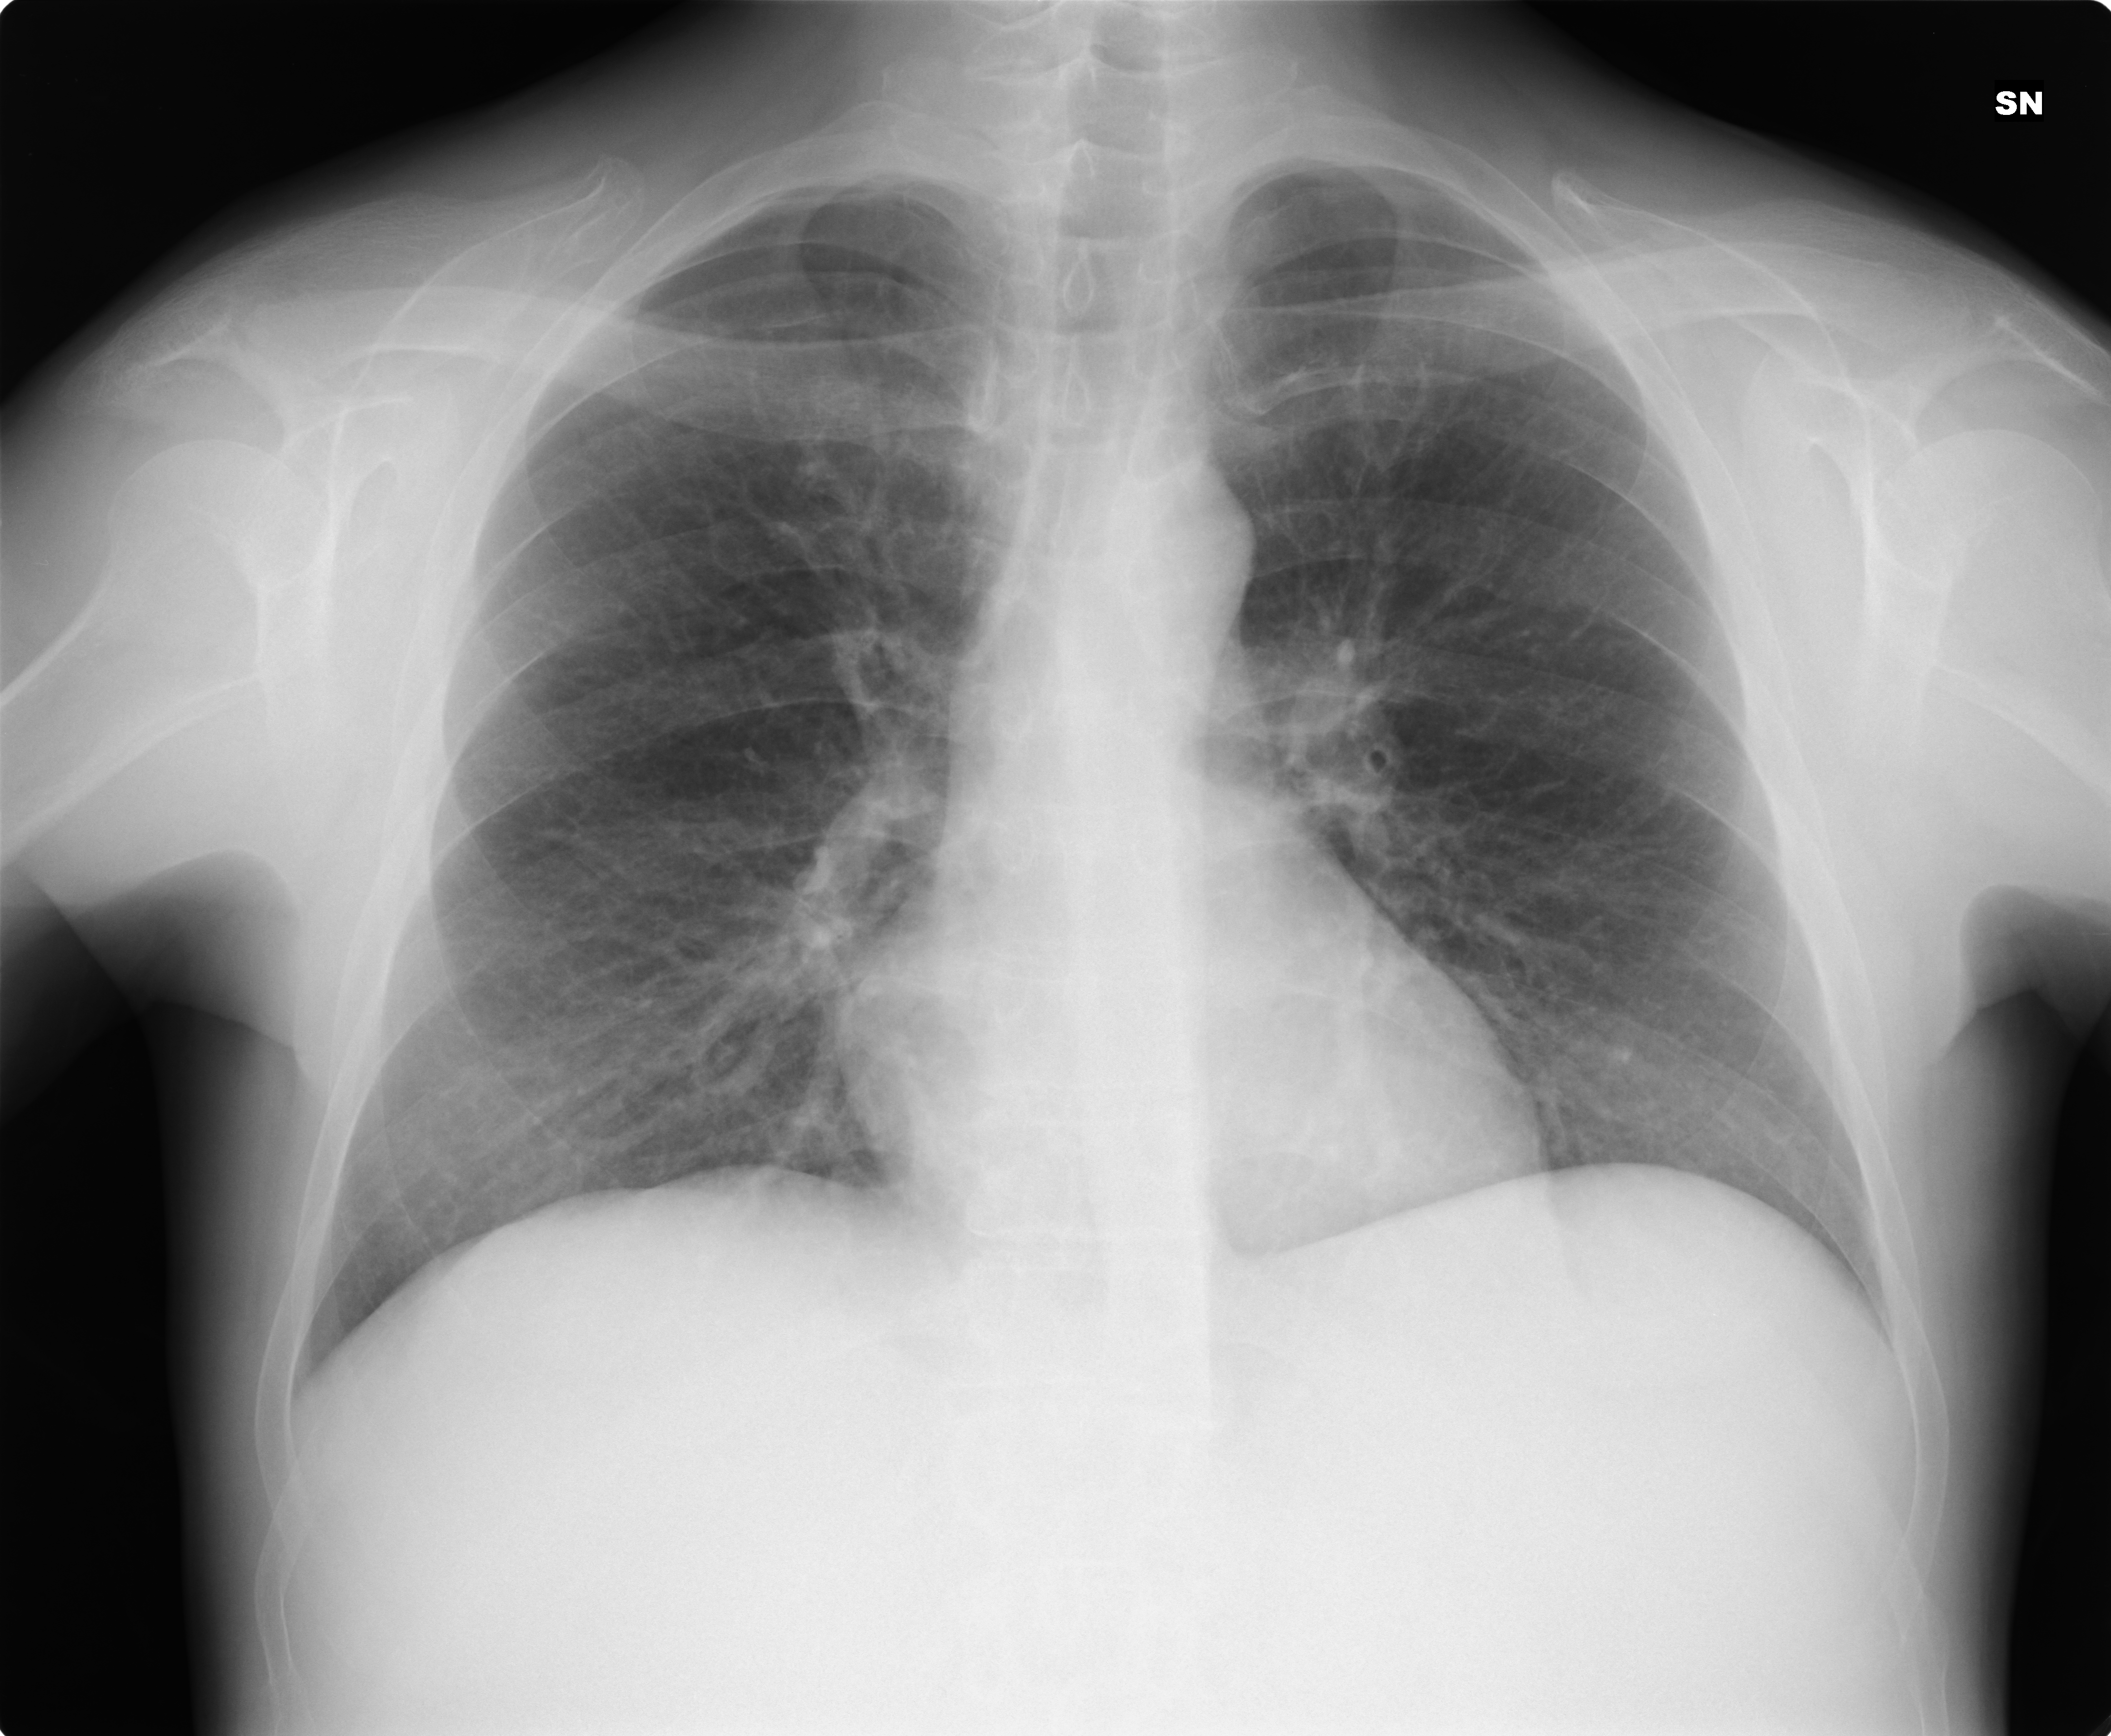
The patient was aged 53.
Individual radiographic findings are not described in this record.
Examination: chest X-ray
Sex: male
Radiologist review: no apparent lung pathology
COVID-19 swab: negative (virus not detected)